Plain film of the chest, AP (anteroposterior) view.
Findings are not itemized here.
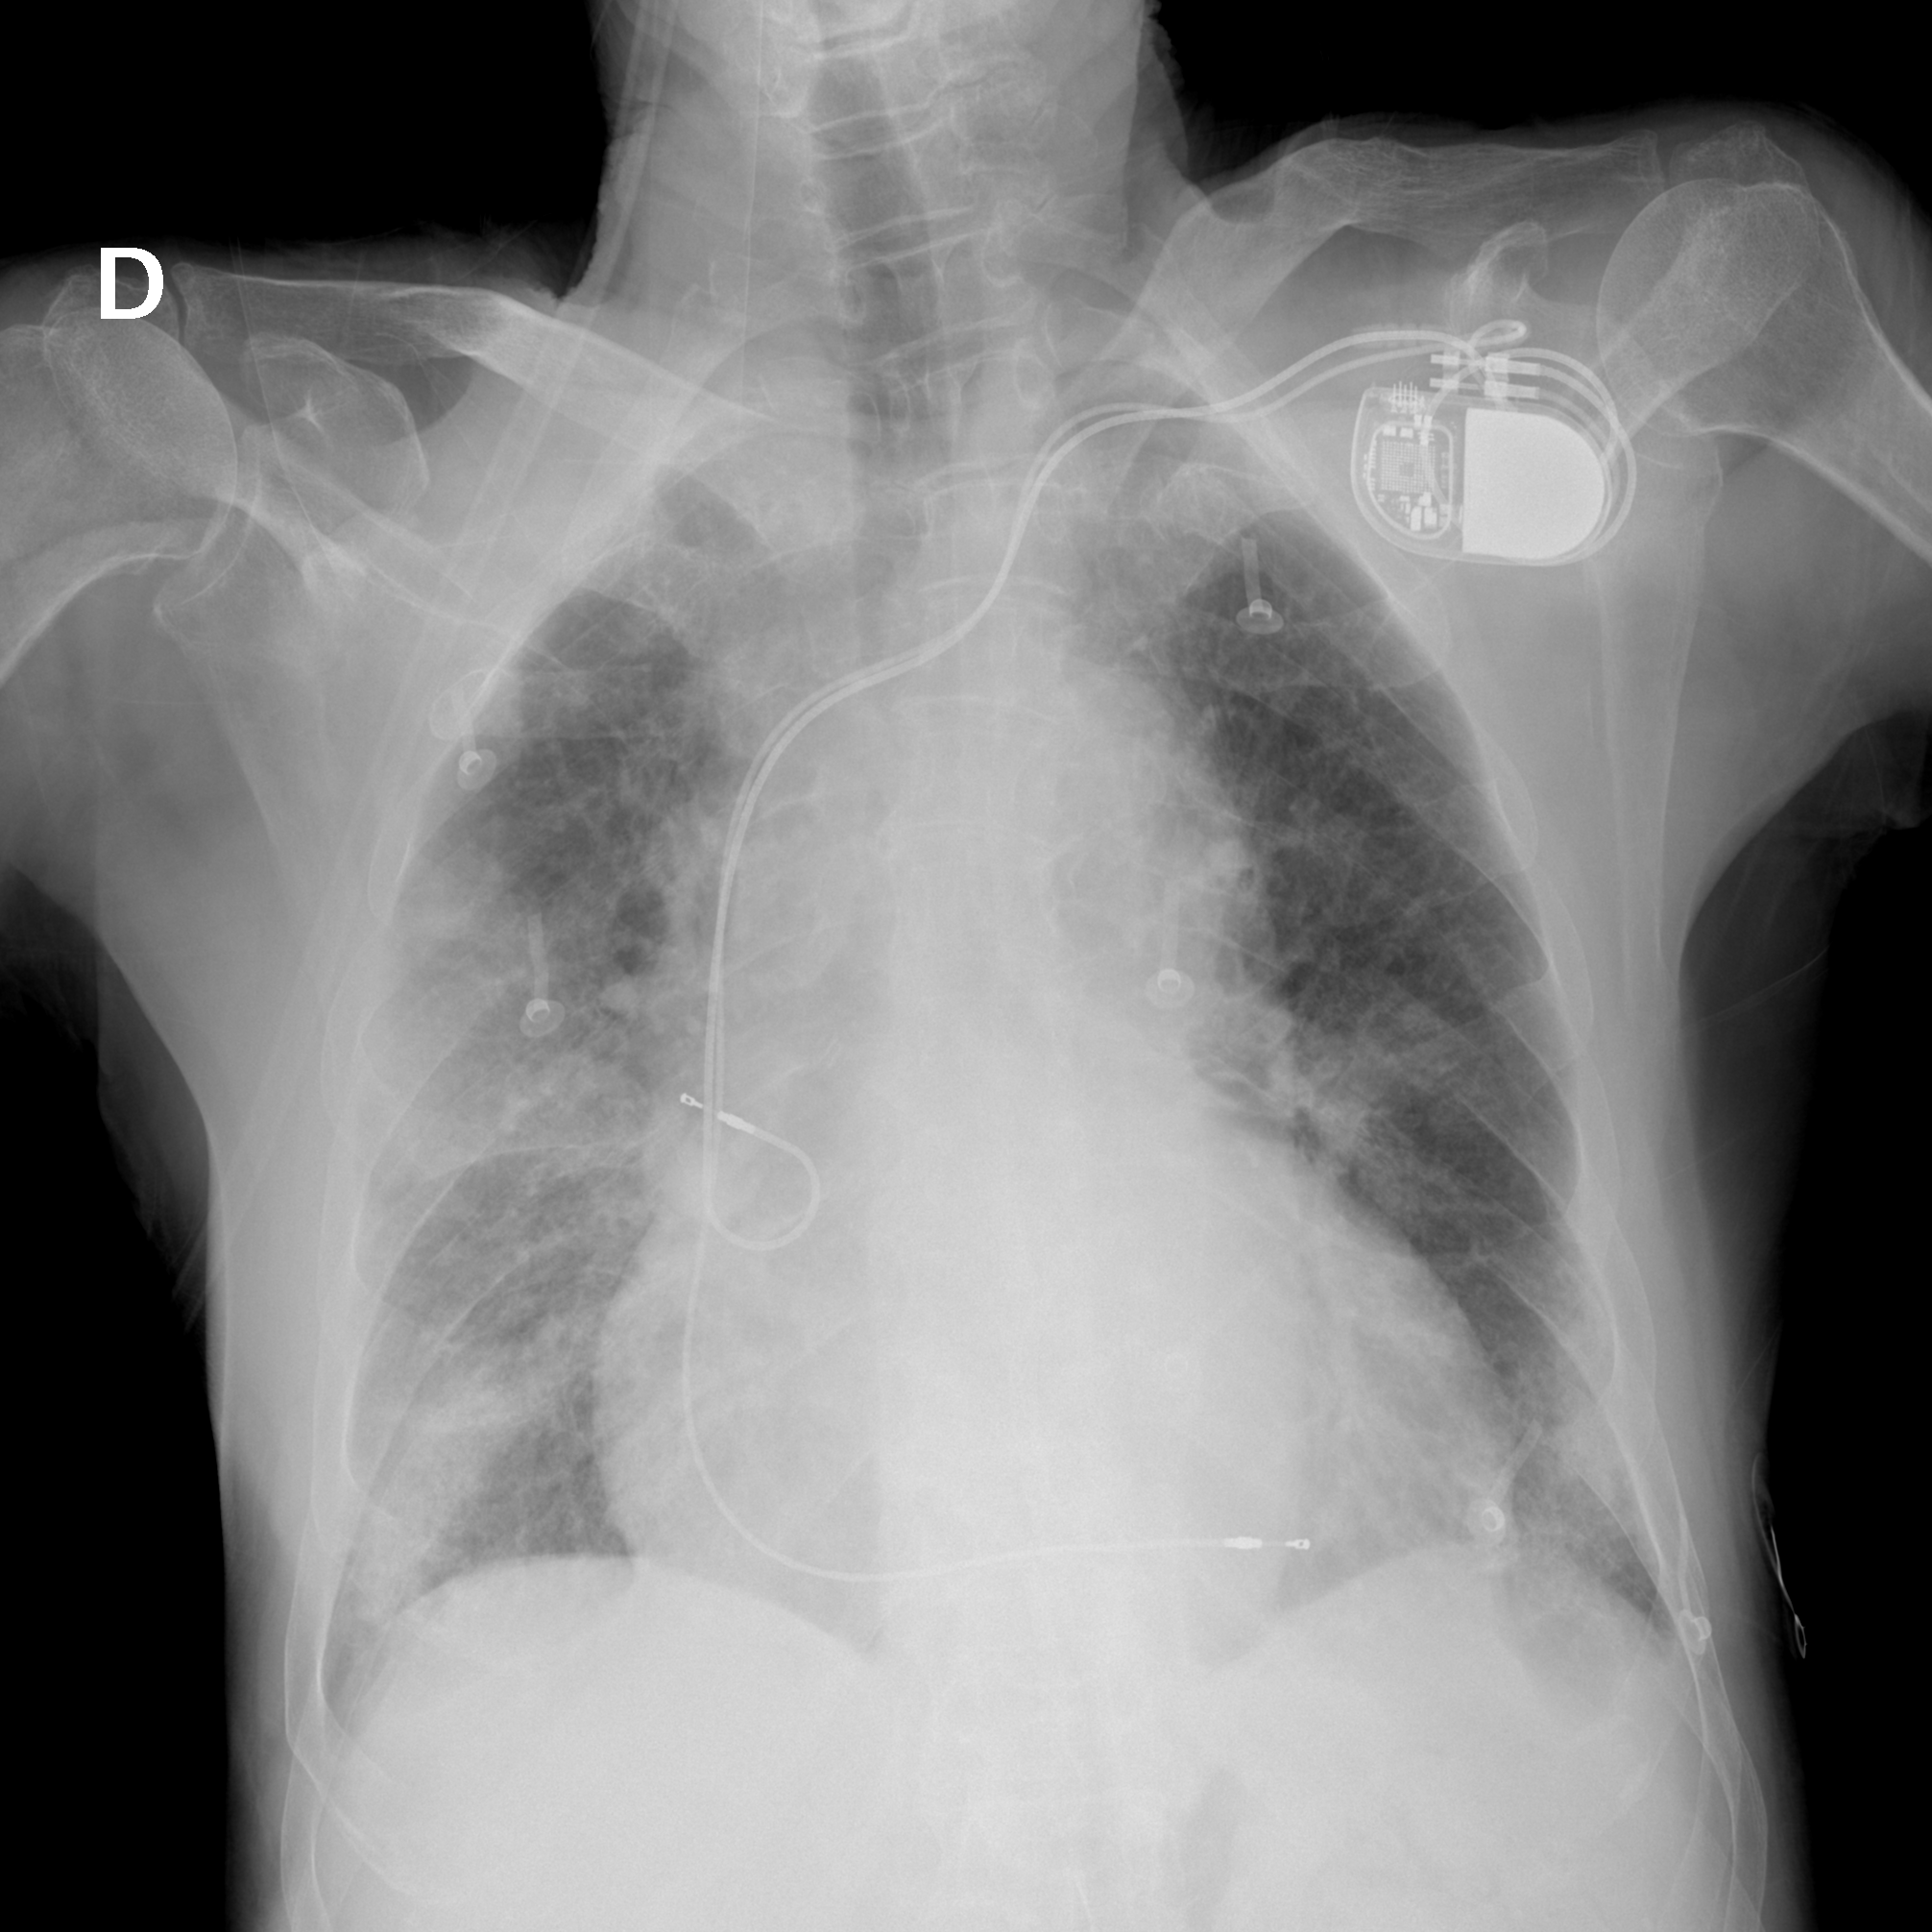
{"sars_cov_2_swab": "positive"}